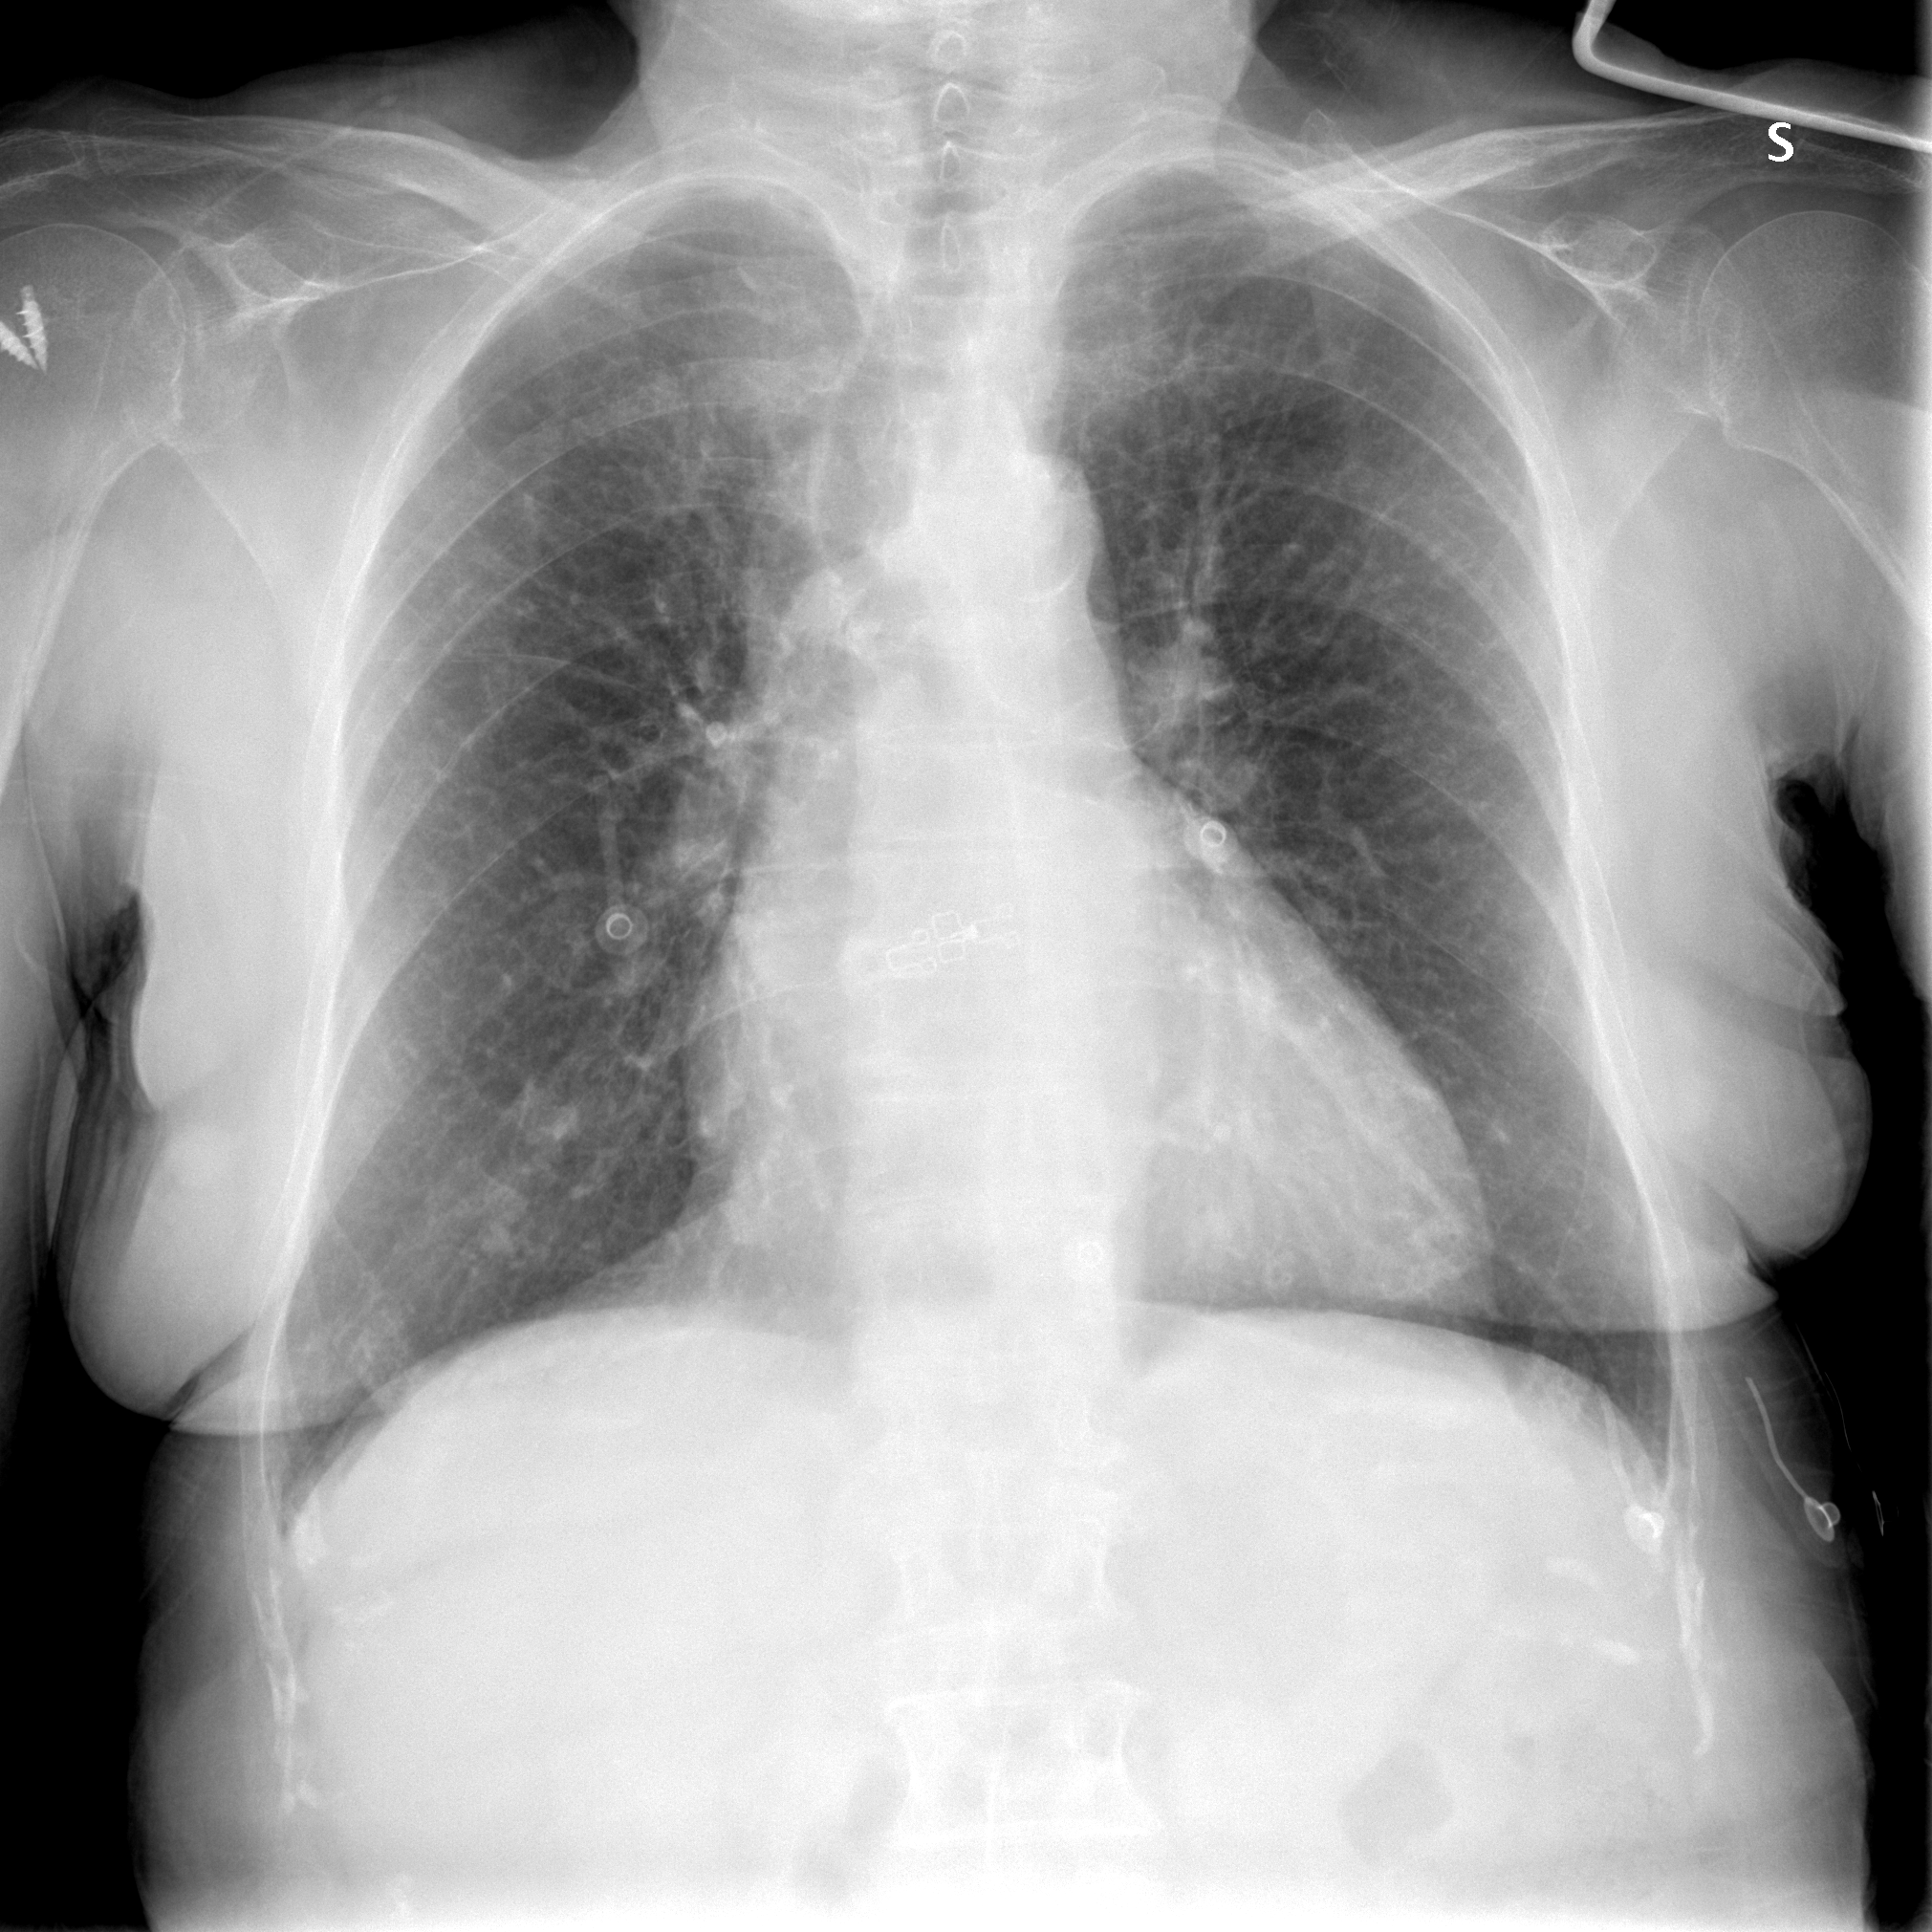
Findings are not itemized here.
Chest X-ray.
LABORATORY (SARS-CoV-2, nasopharyngeal swab):
Negative (virus not detected).
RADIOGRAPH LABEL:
No apparent lung abnormality.